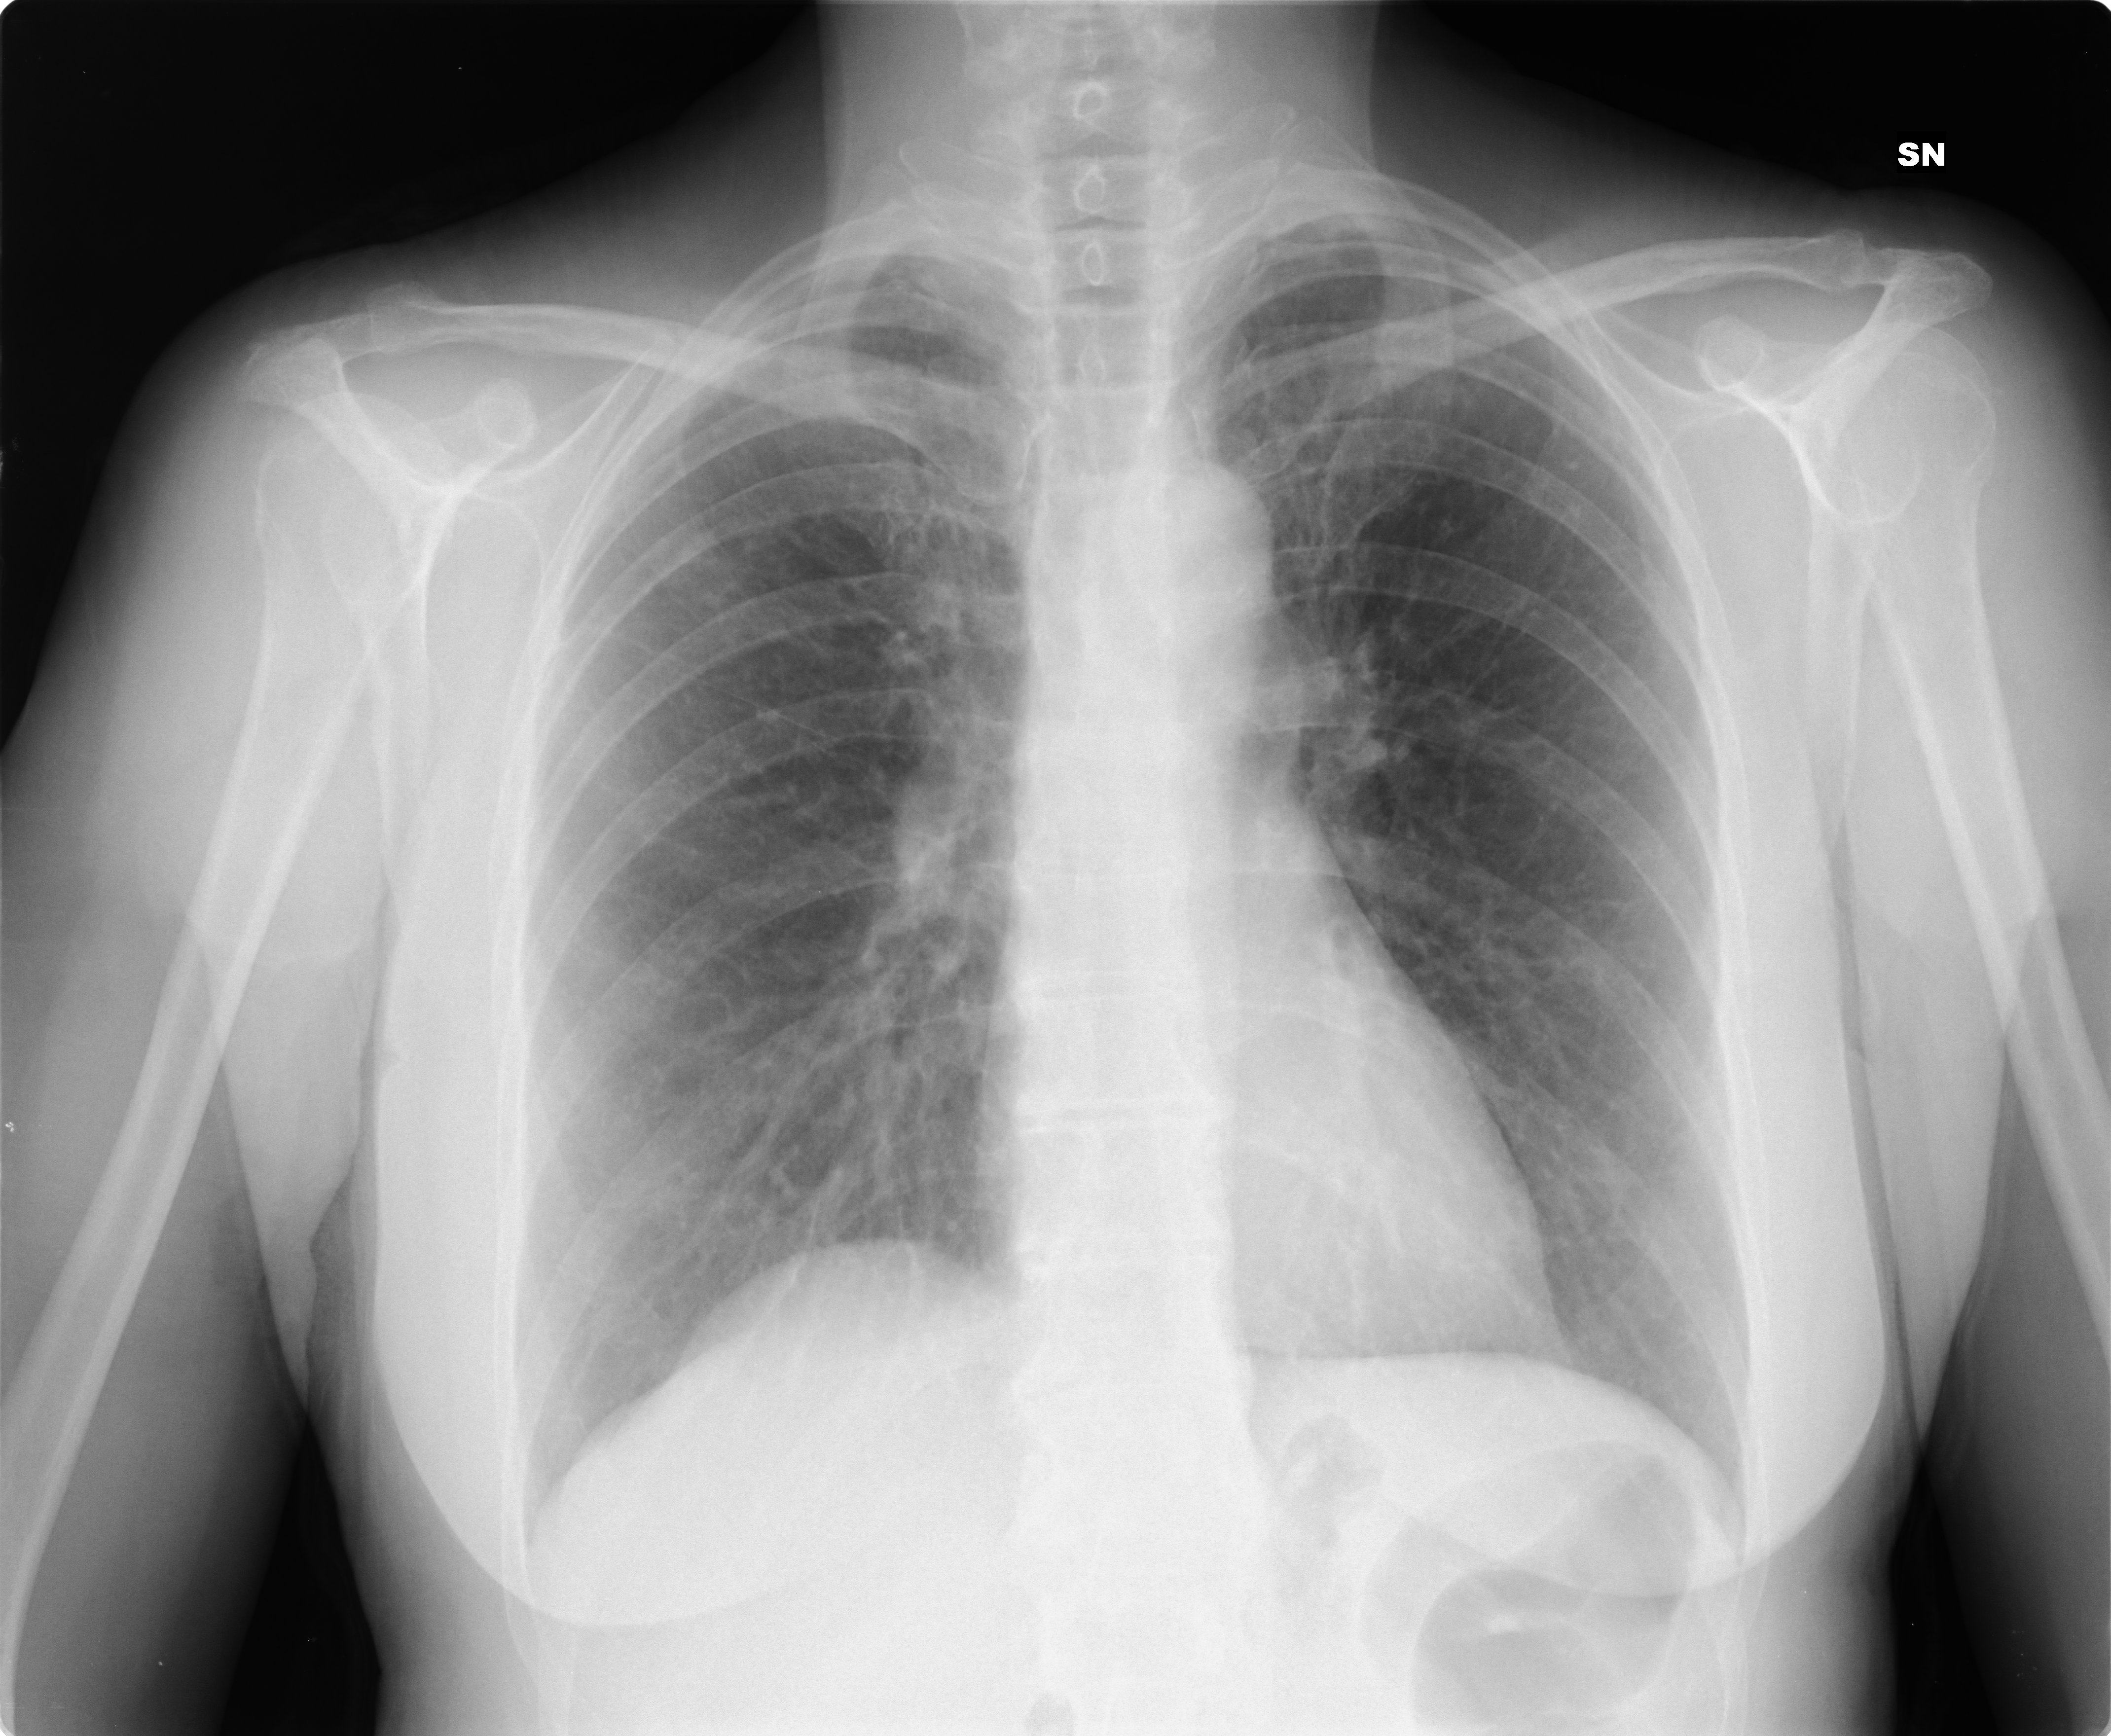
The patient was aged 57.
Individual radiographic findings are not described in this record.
{
  "study": "chest X-ray",
  "patient_sex": "female",
  "sars_cov_2_swab": "negative (virus not detected)",
  "radiologist_label": "no apparent lung abnormality"
}